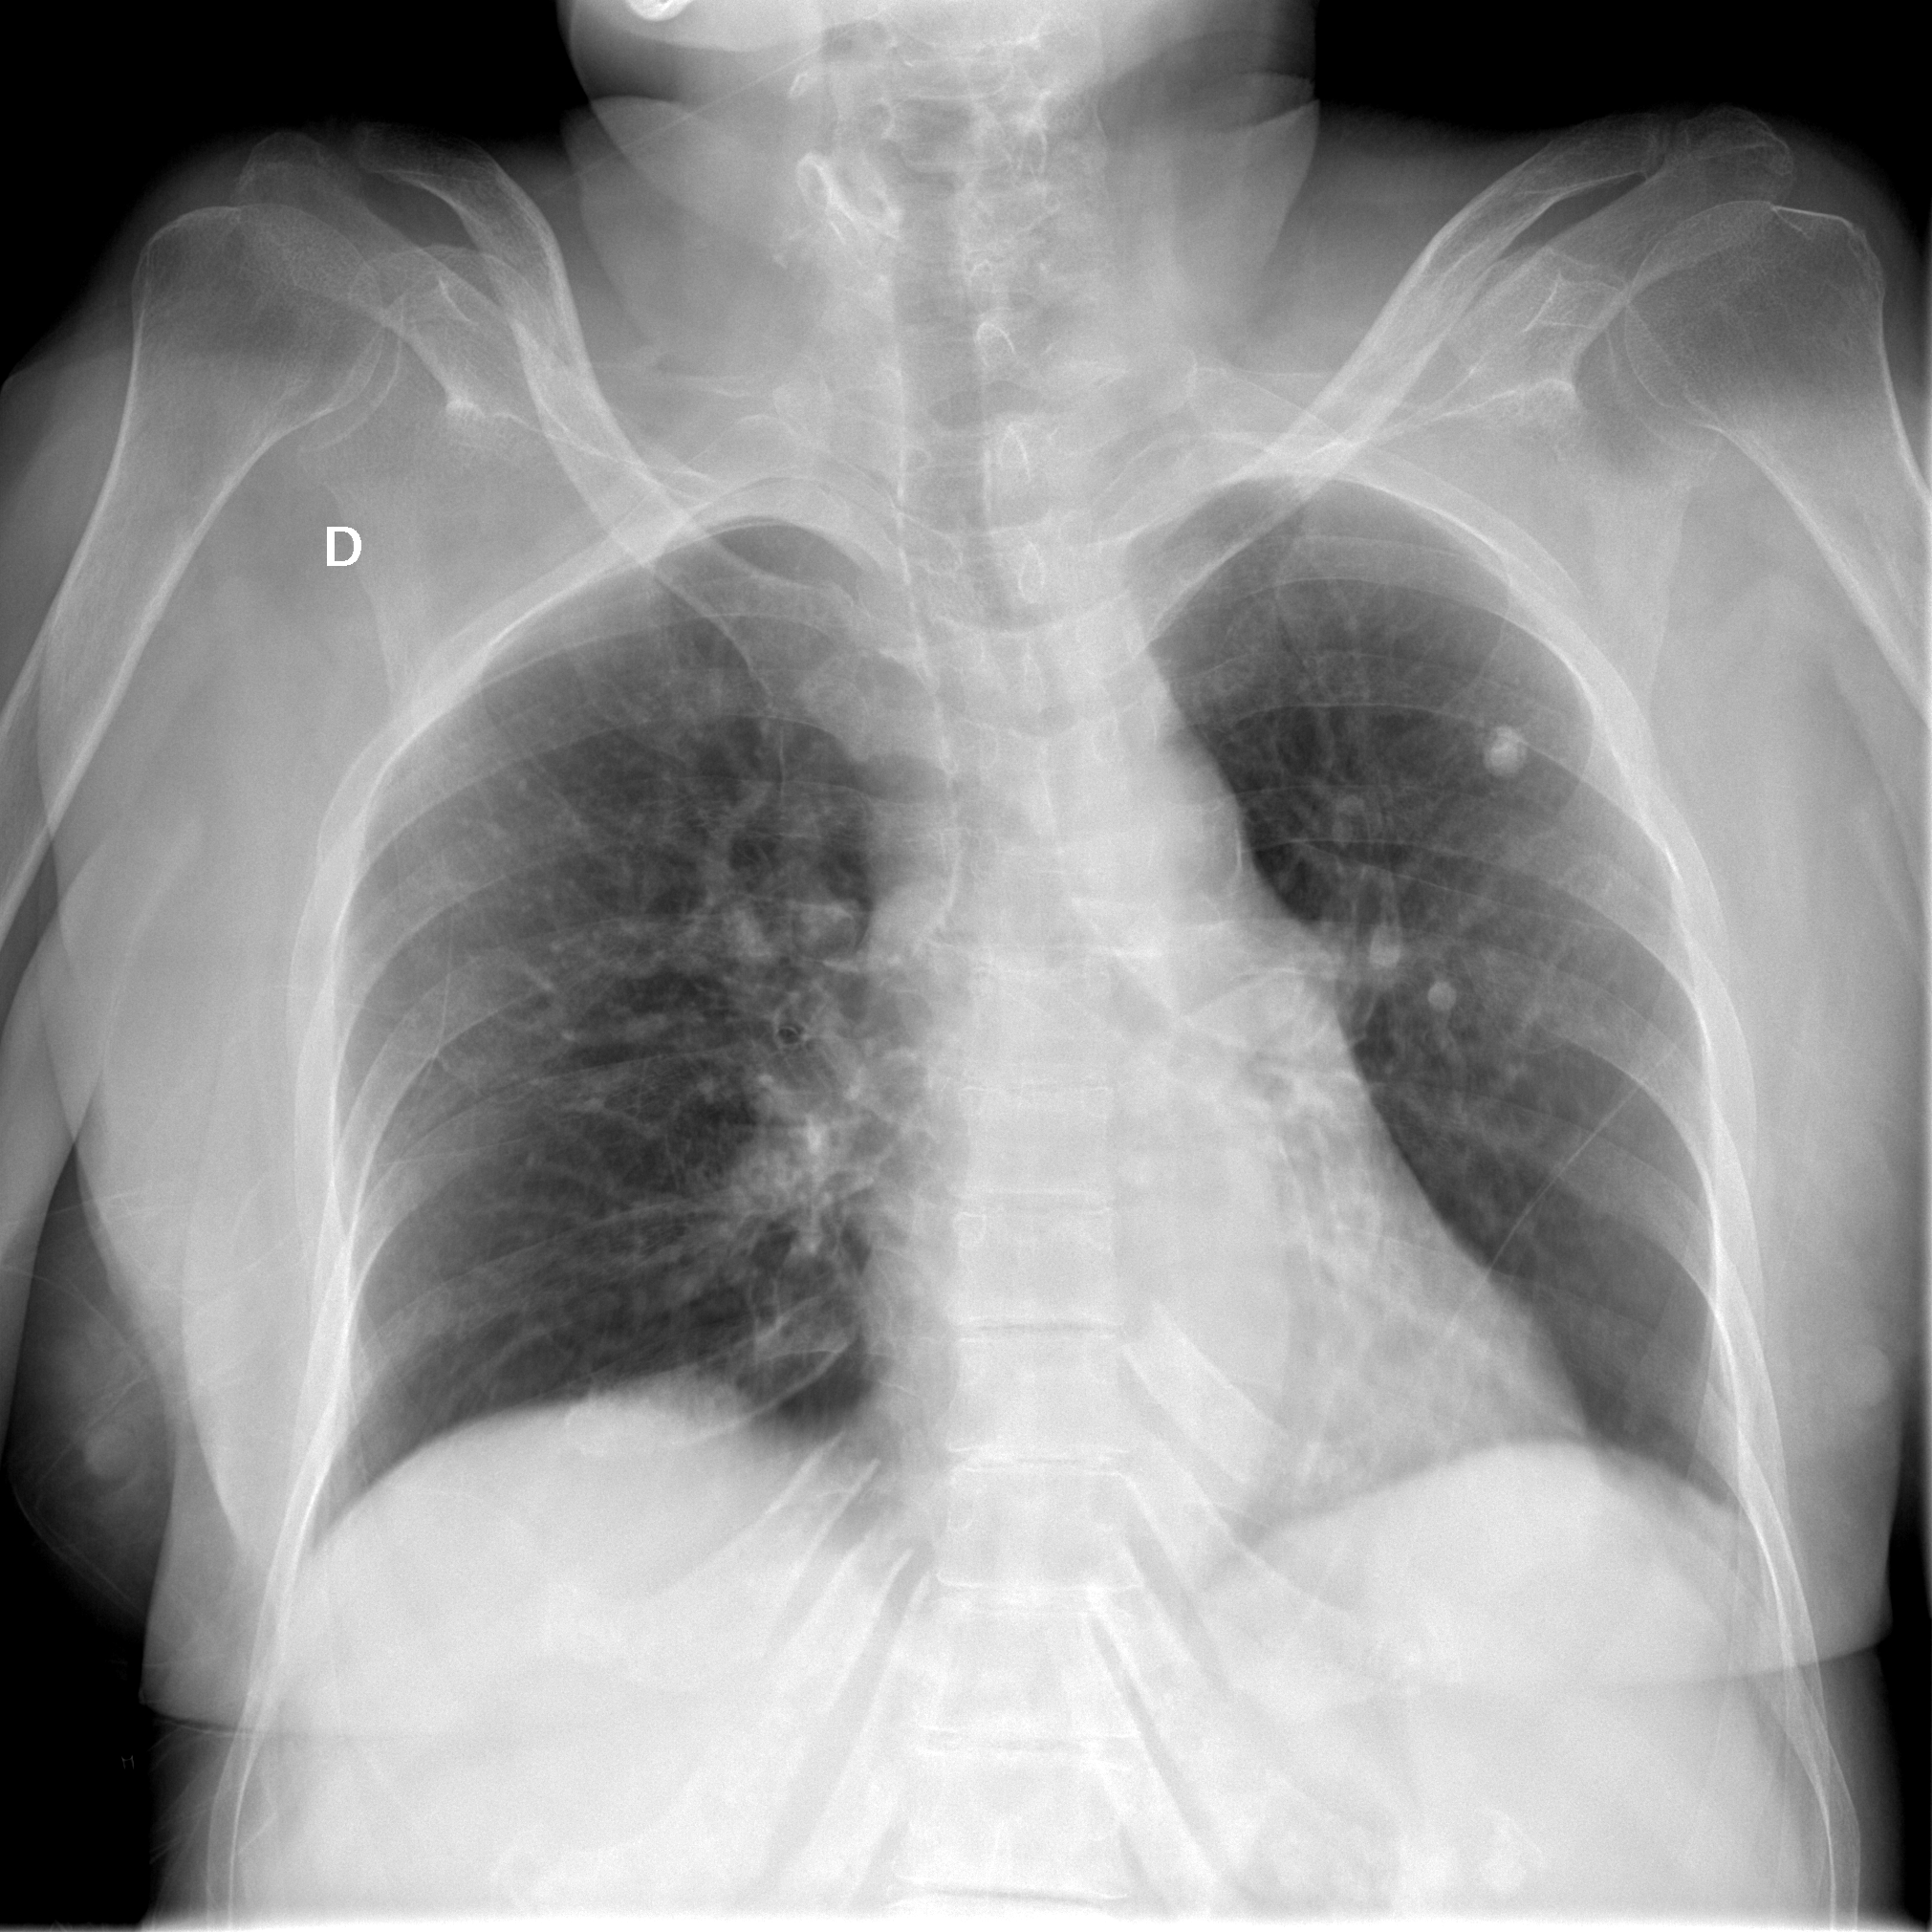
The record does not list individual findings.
Radiograph of the thorax, AP projection.
The patient's COVID-19 swab test came back negative.
The examination was labelled abnormal.